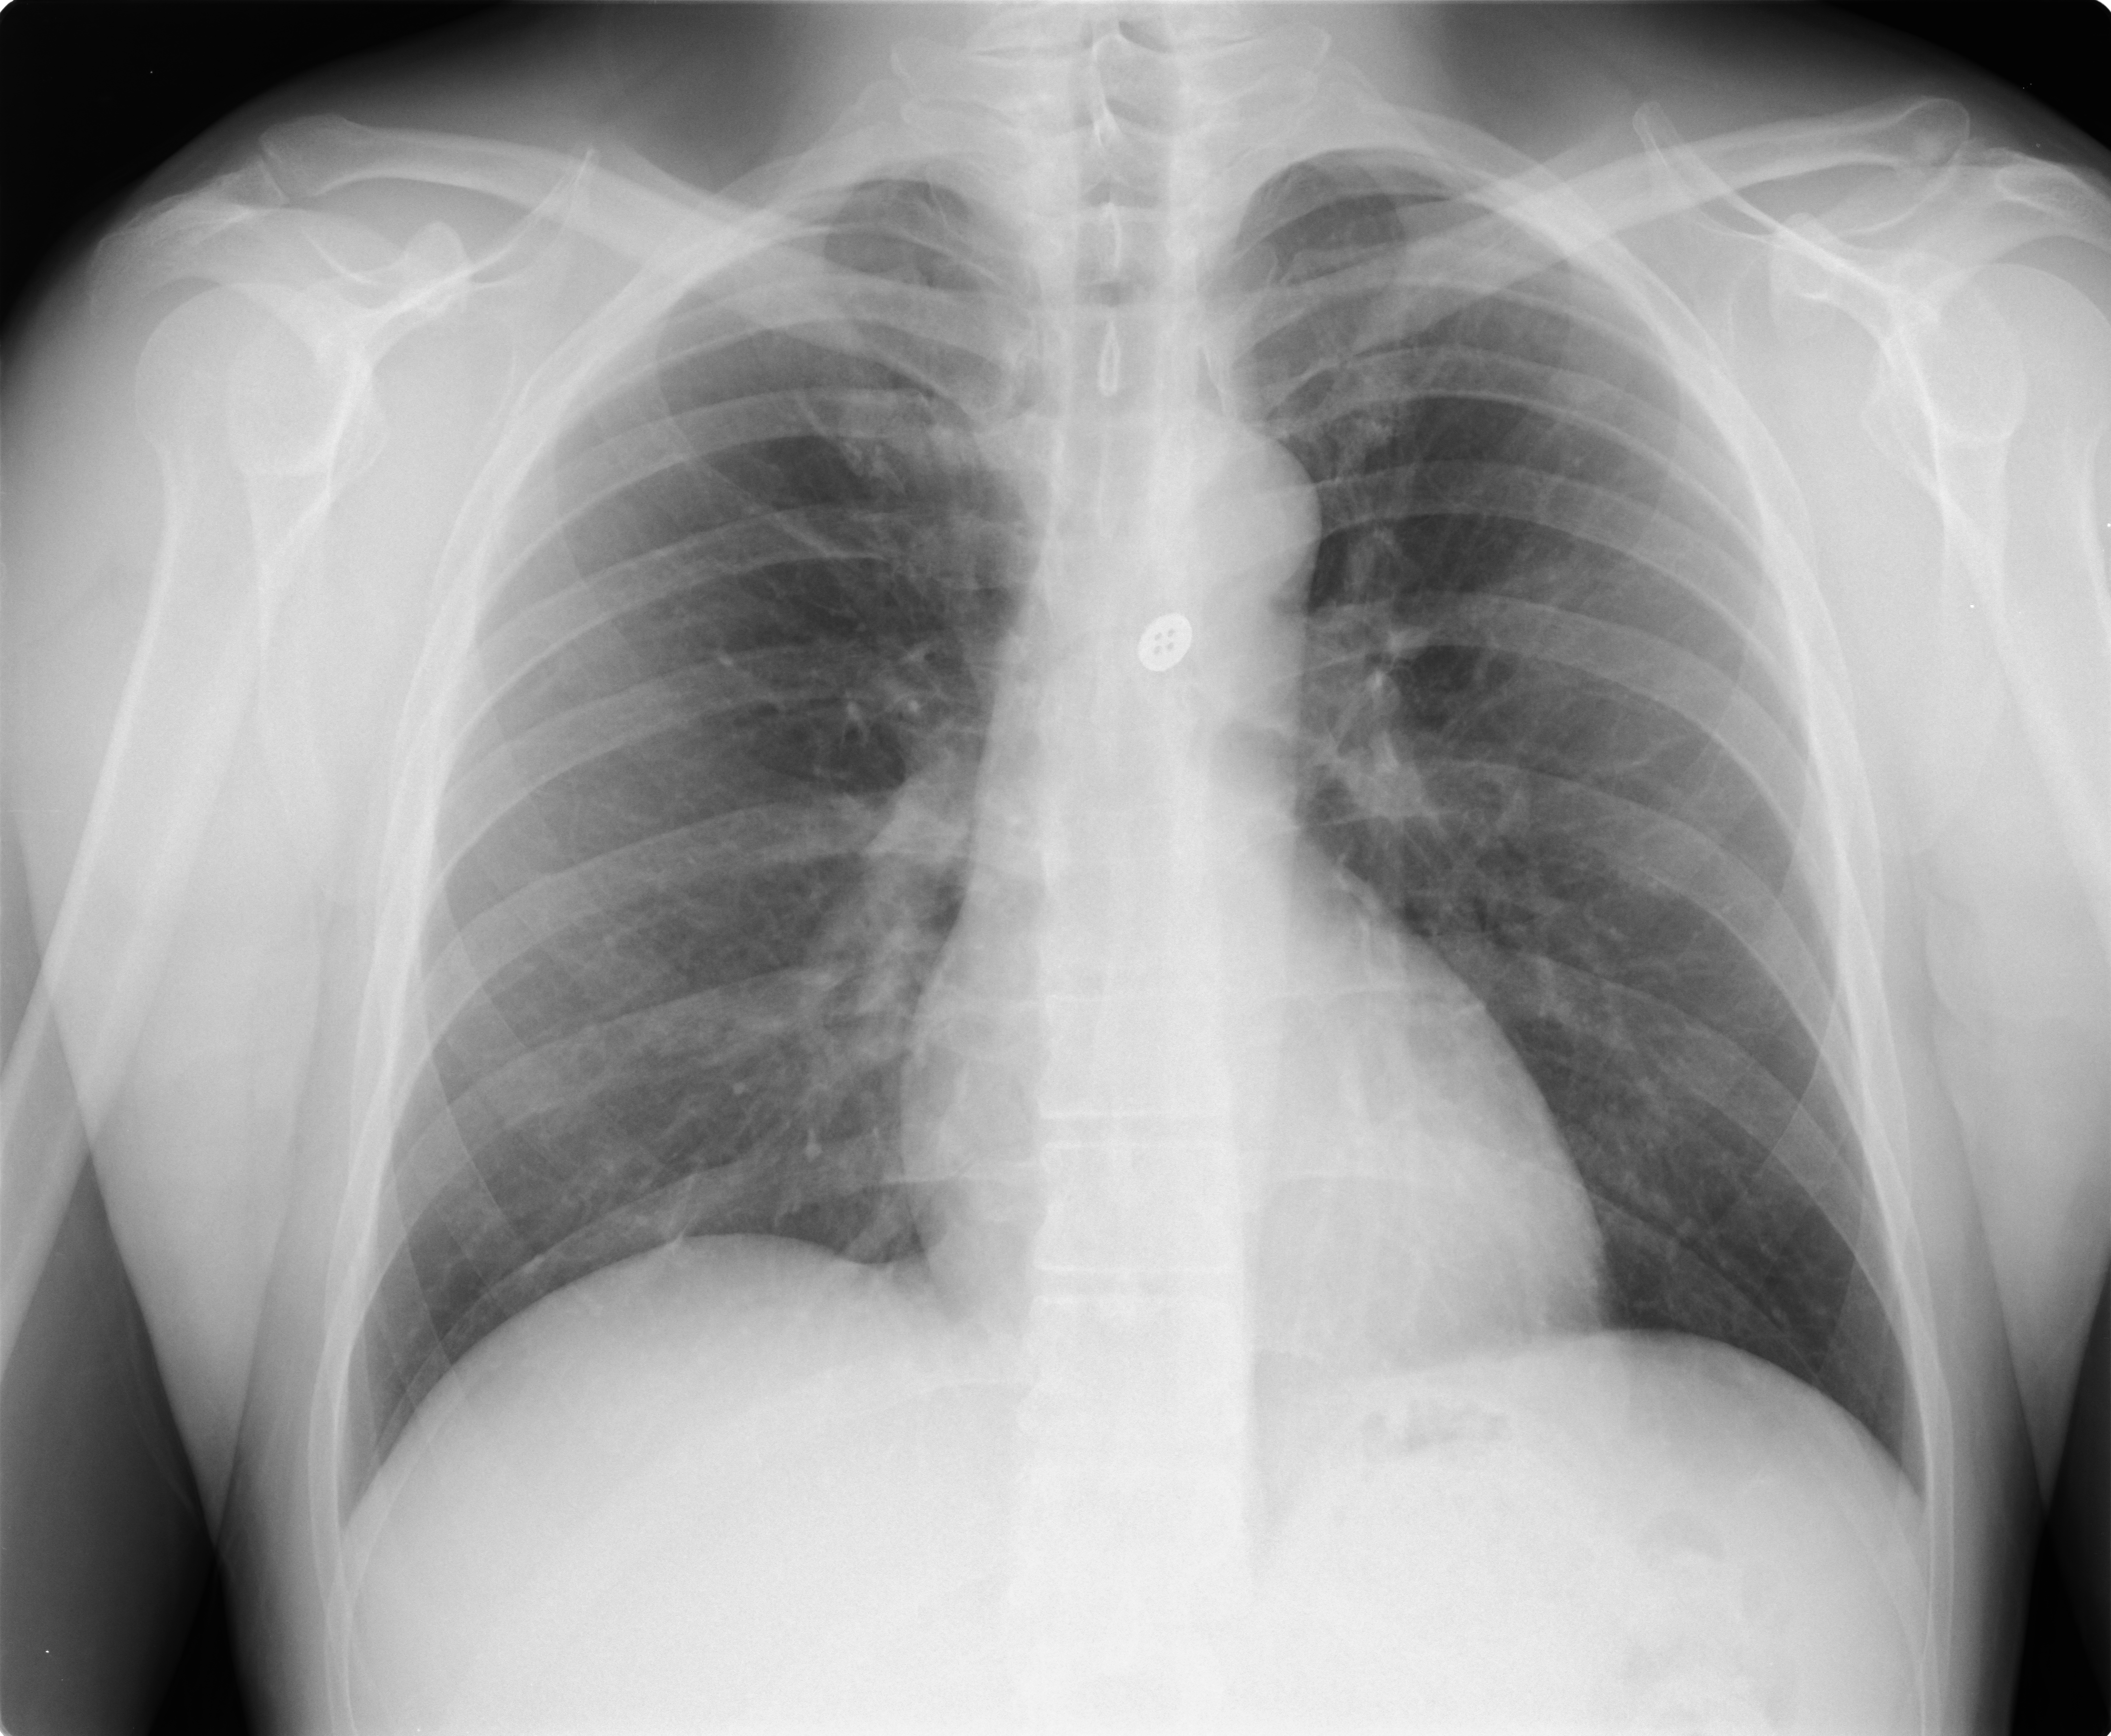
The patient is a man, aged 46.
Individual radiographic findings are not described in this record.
Examination: chest radiograph.
A nasopharyngeal swab confirmed SARS-CoV-2 infection in this patient.
The examination was labelled abnormal by radiologists.